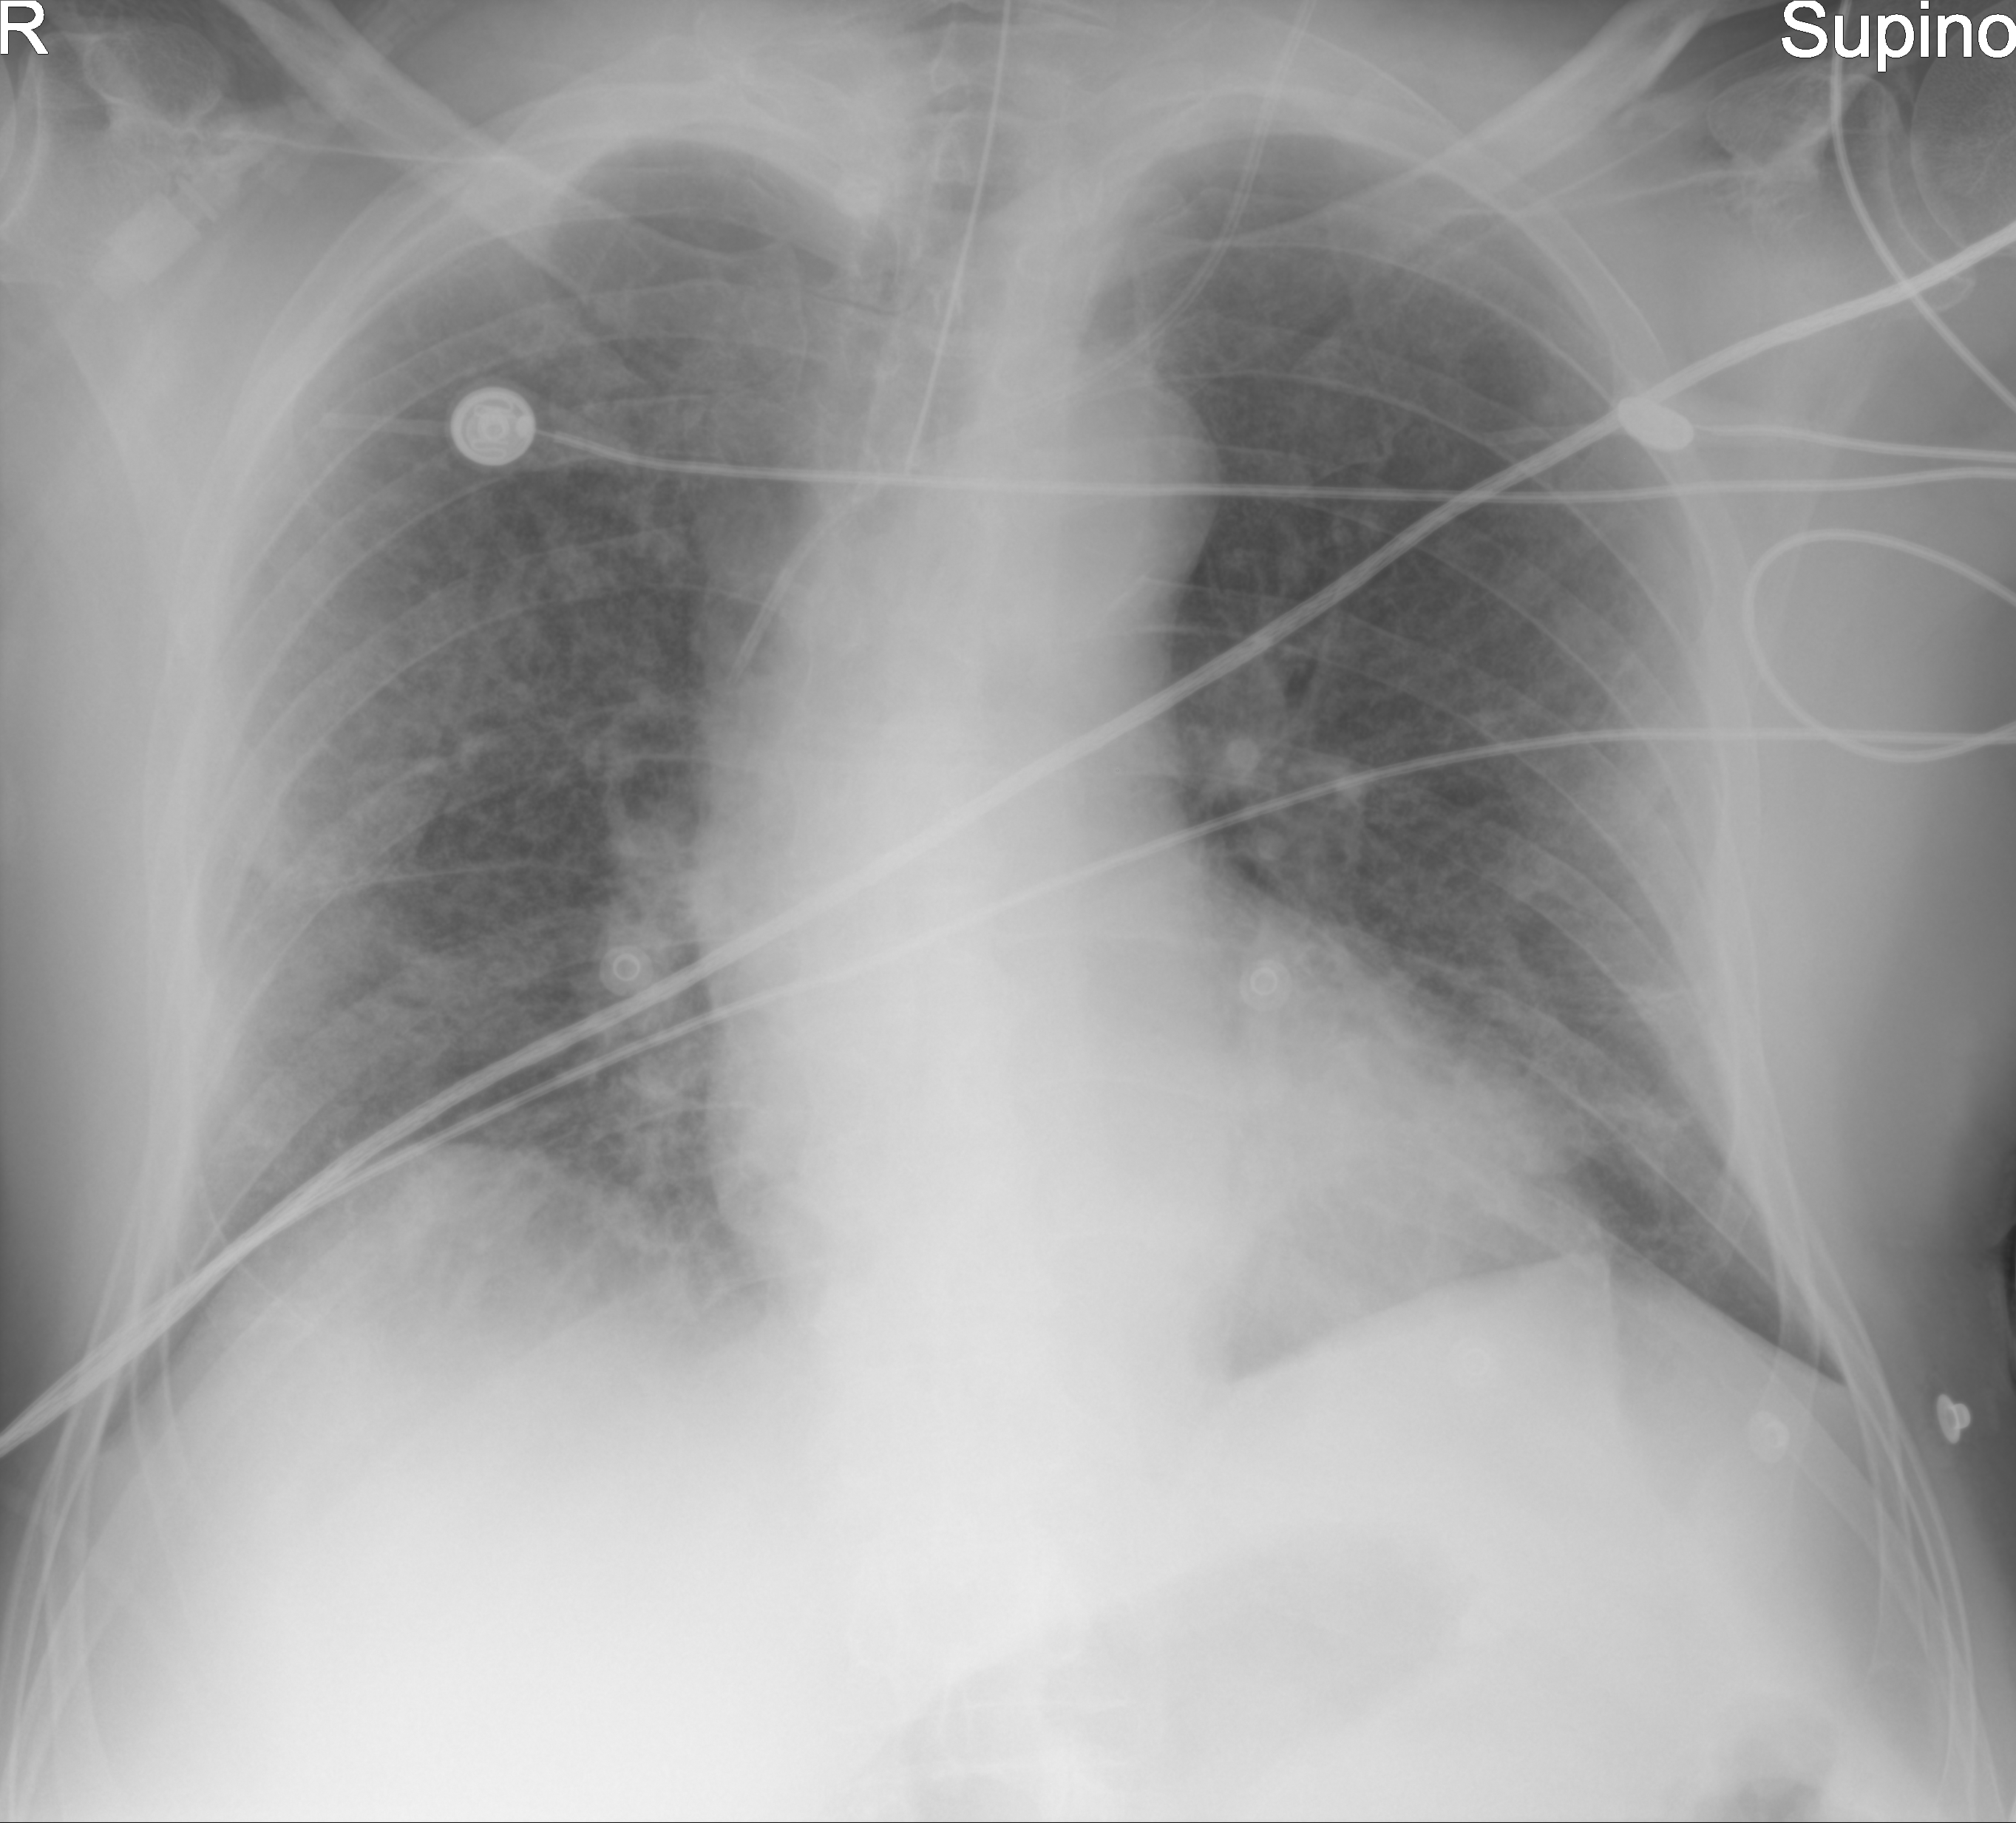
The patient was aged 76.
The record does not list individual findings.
{
  "study": "chest radiograph",
  "view": "anteroposterior (AP)",
  "patient_sex": "male",
  "sars_cov_2_swab": "positive (virus detected)"
}